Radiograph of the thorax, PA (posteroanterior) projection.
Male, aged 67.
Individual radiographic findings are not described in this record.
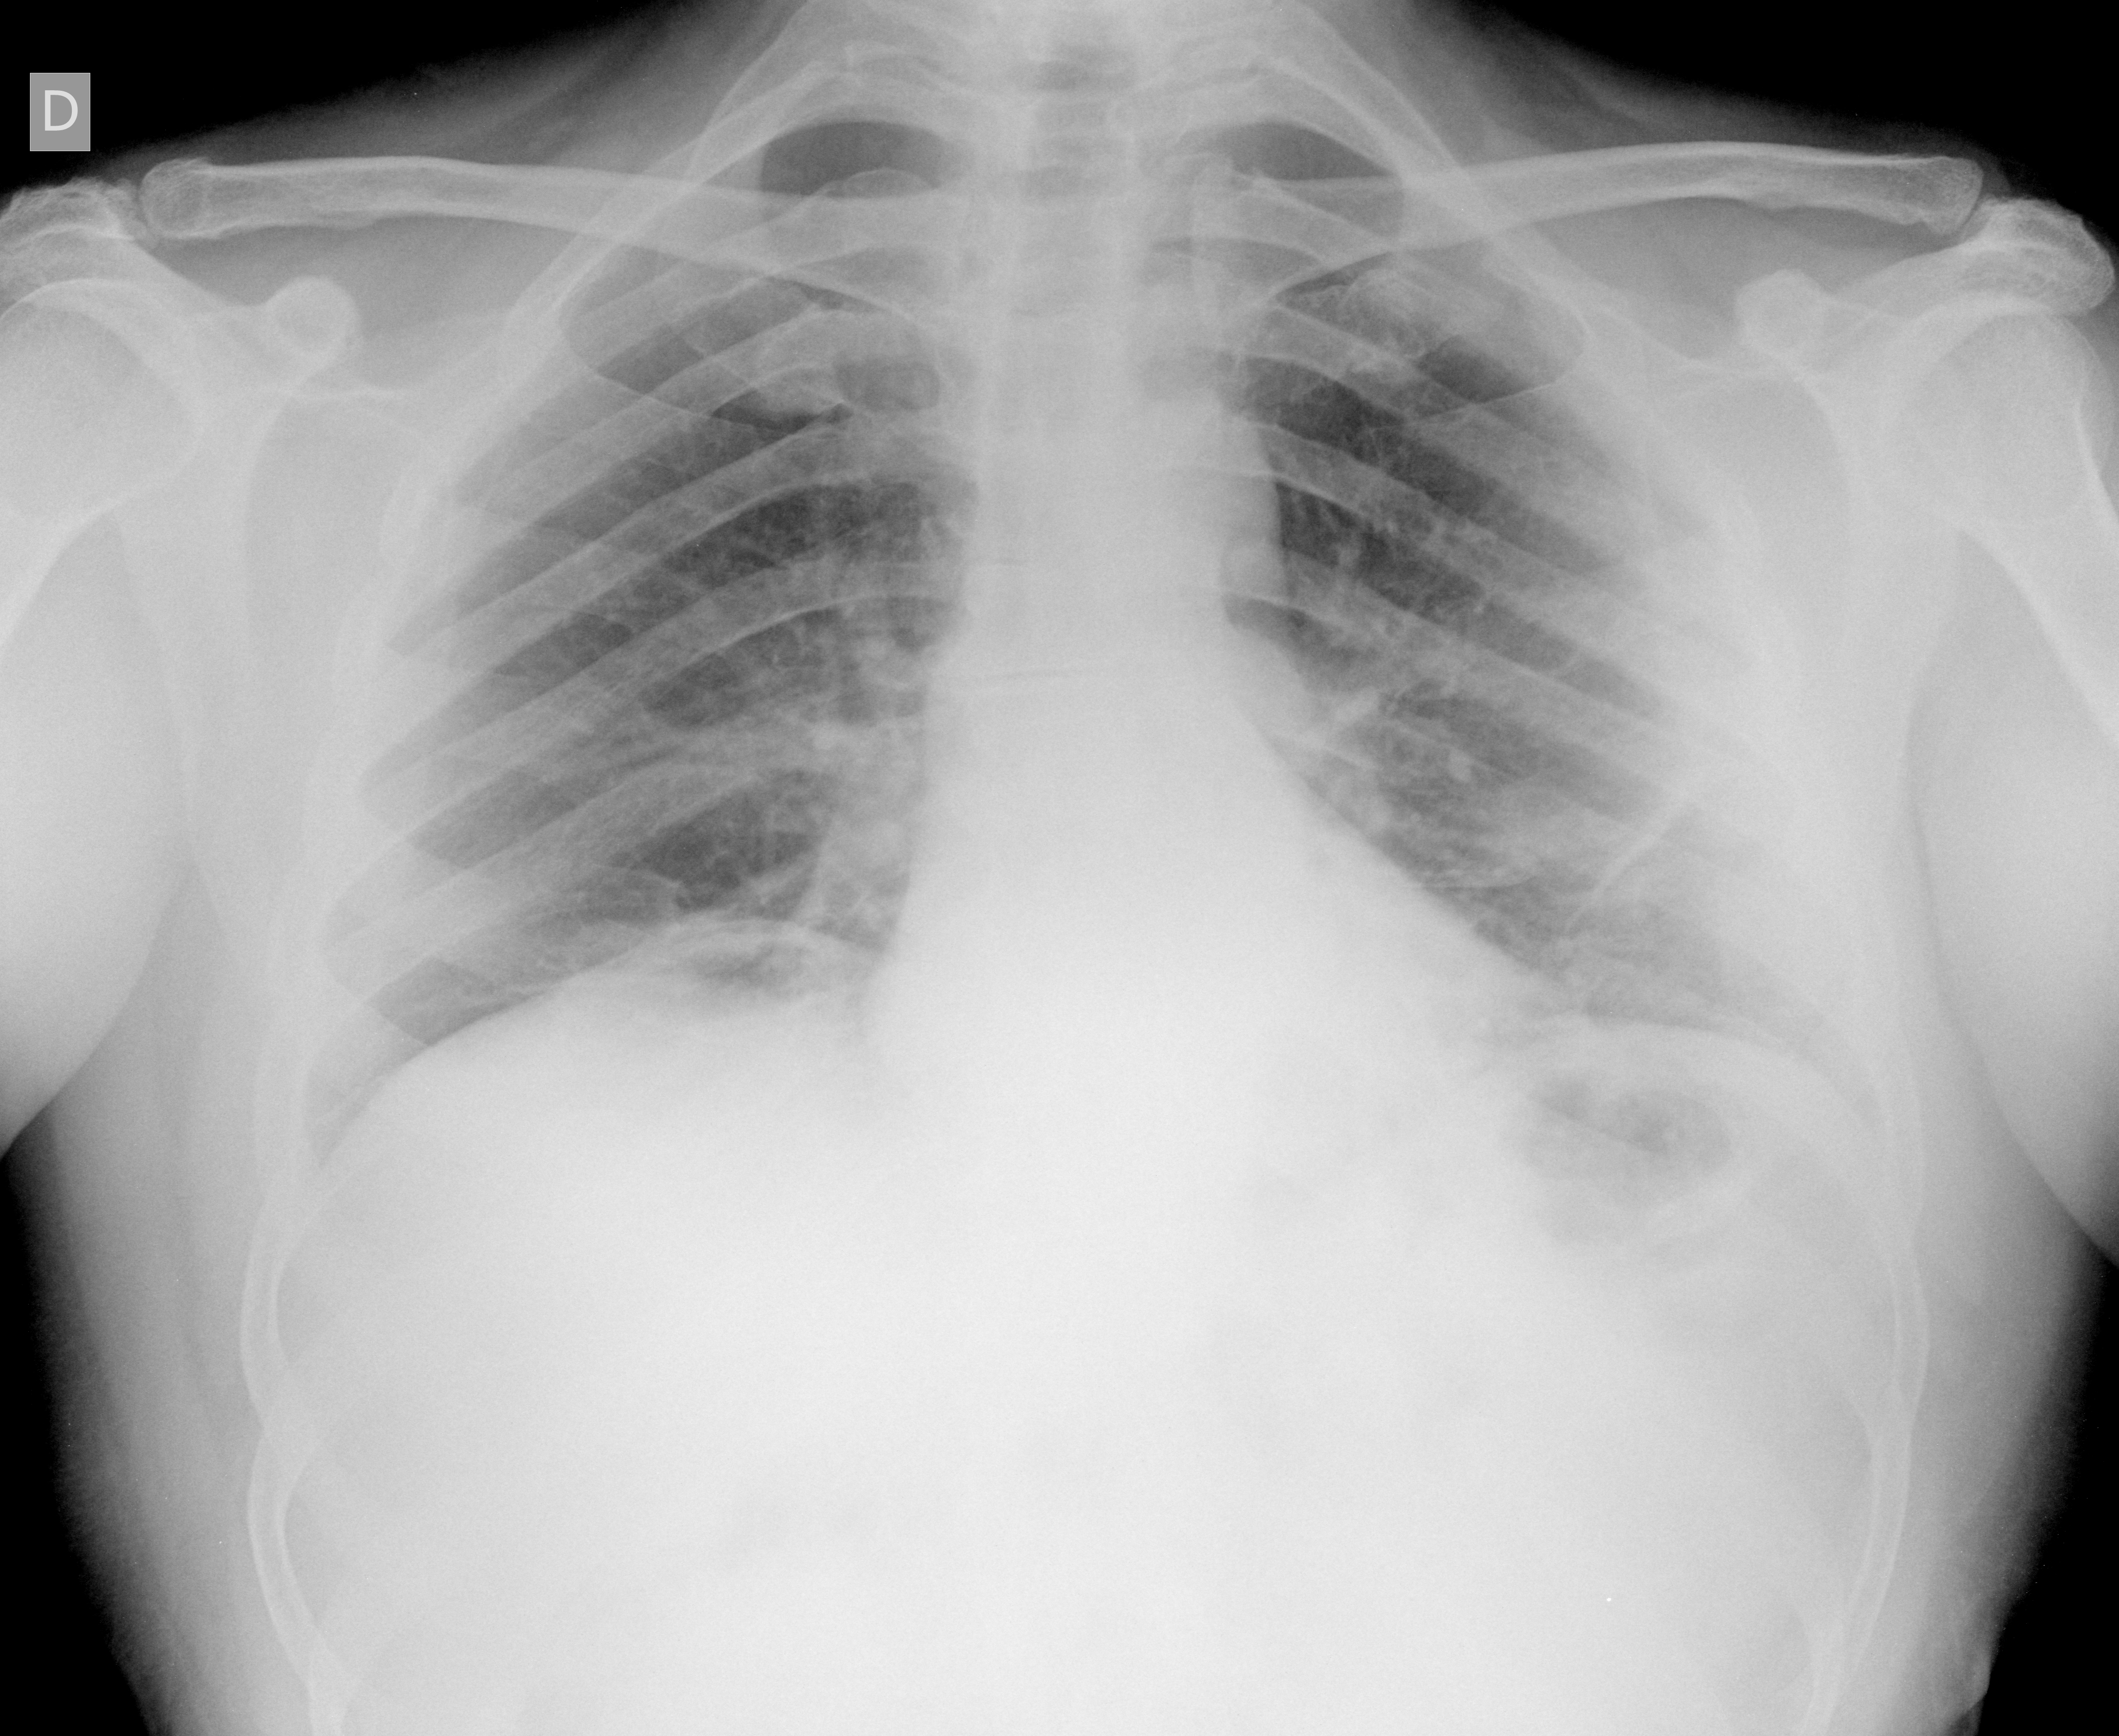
The patient tested positive for COVID-19 on a nasopharyngeal swab.